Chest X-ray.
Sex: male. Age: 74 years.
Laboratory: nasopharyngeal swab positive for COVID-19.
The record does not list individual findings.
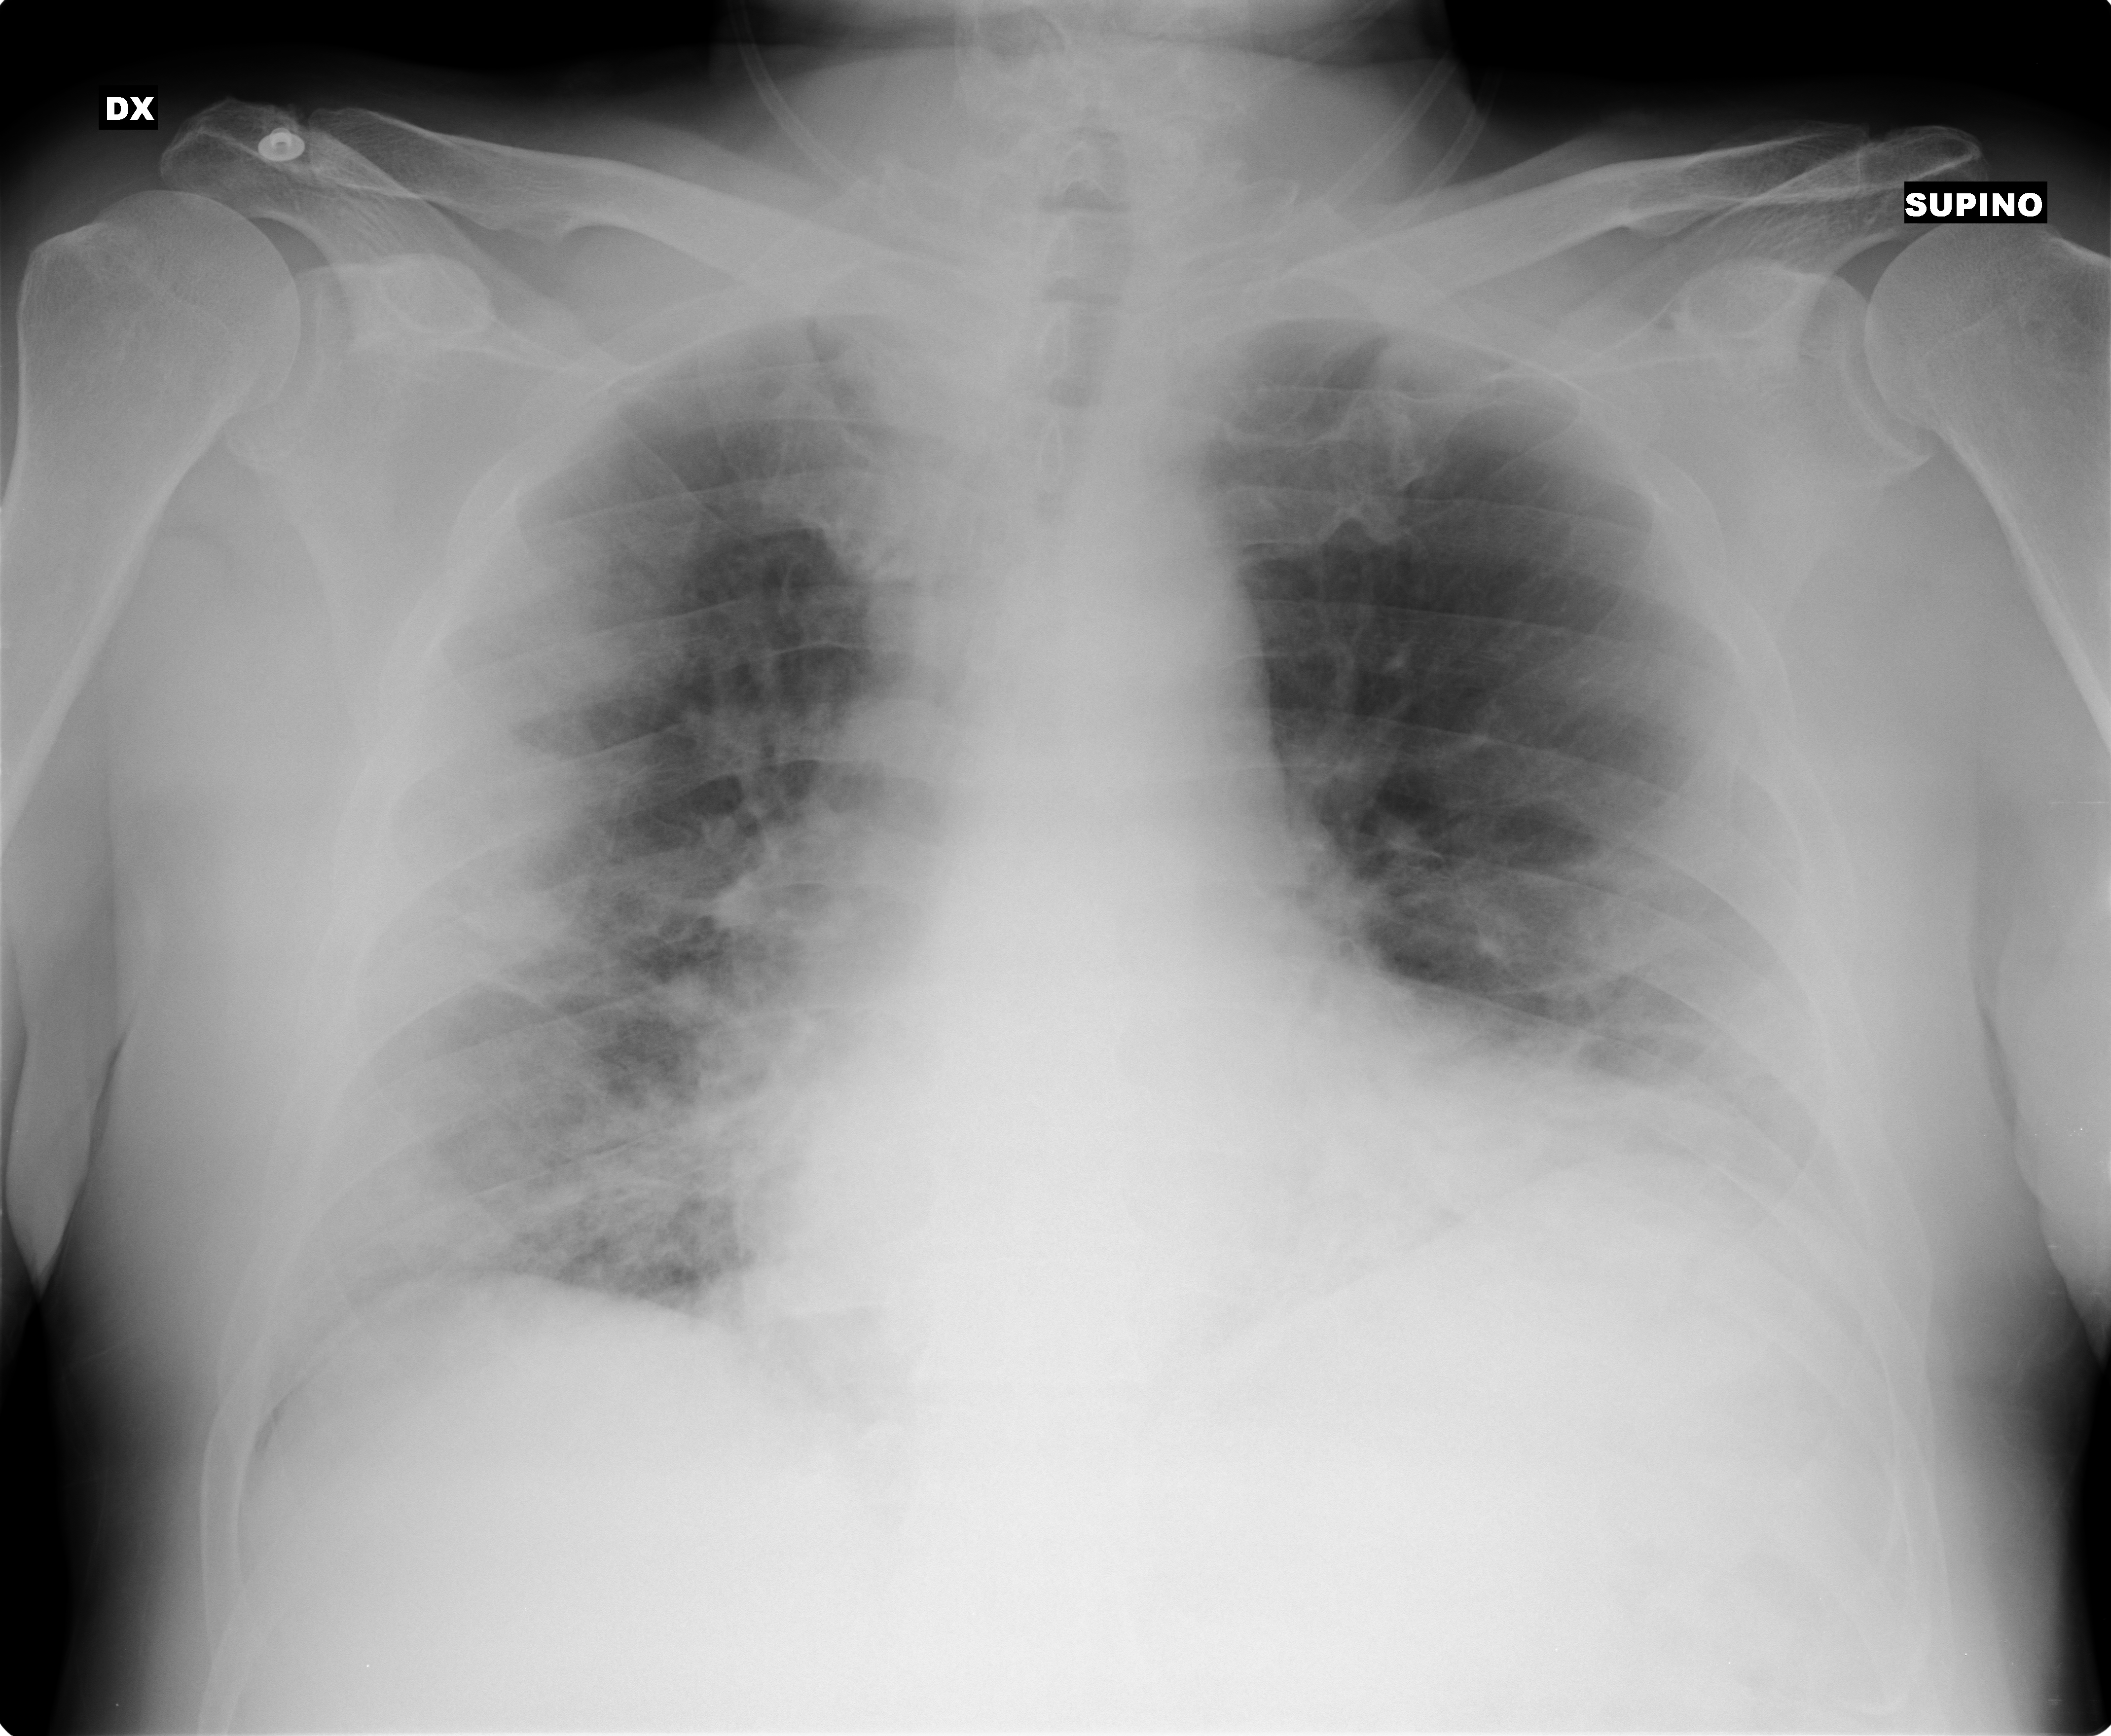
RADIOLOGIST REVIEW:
Abnormal (finding recorded).